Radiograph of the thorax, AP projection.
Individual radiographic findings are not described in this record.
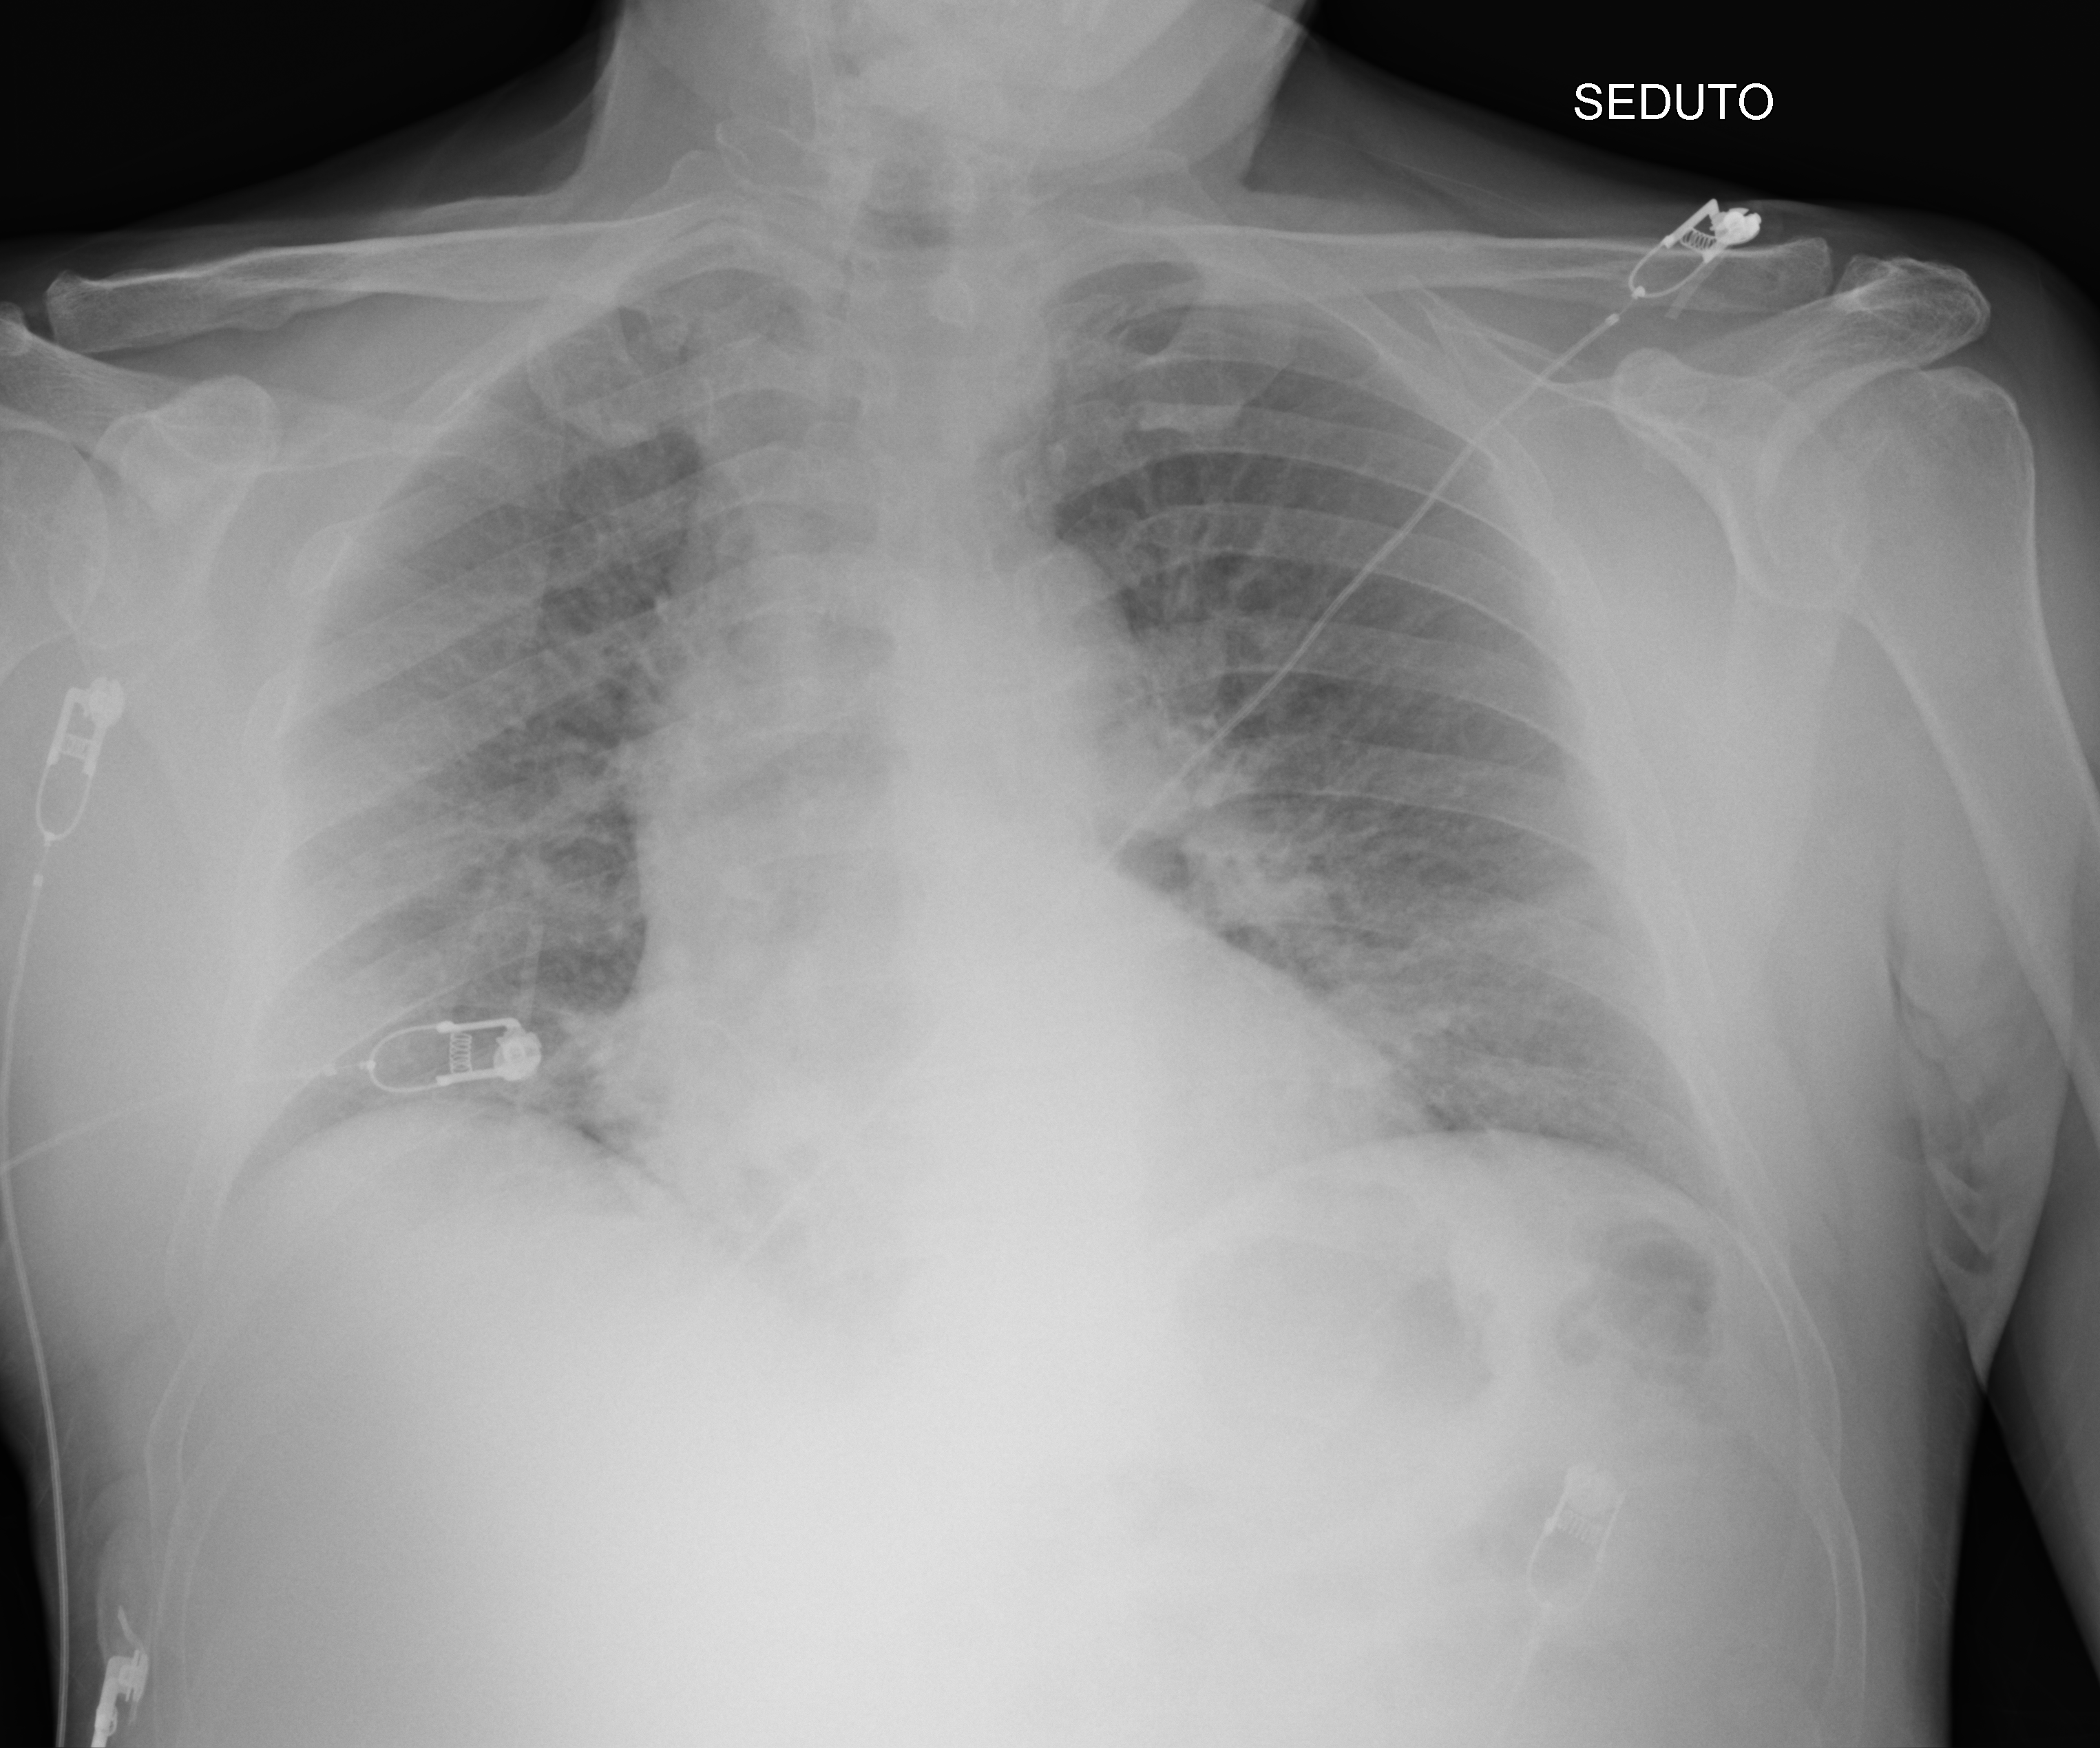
COVID-19 swab result:
Negative.